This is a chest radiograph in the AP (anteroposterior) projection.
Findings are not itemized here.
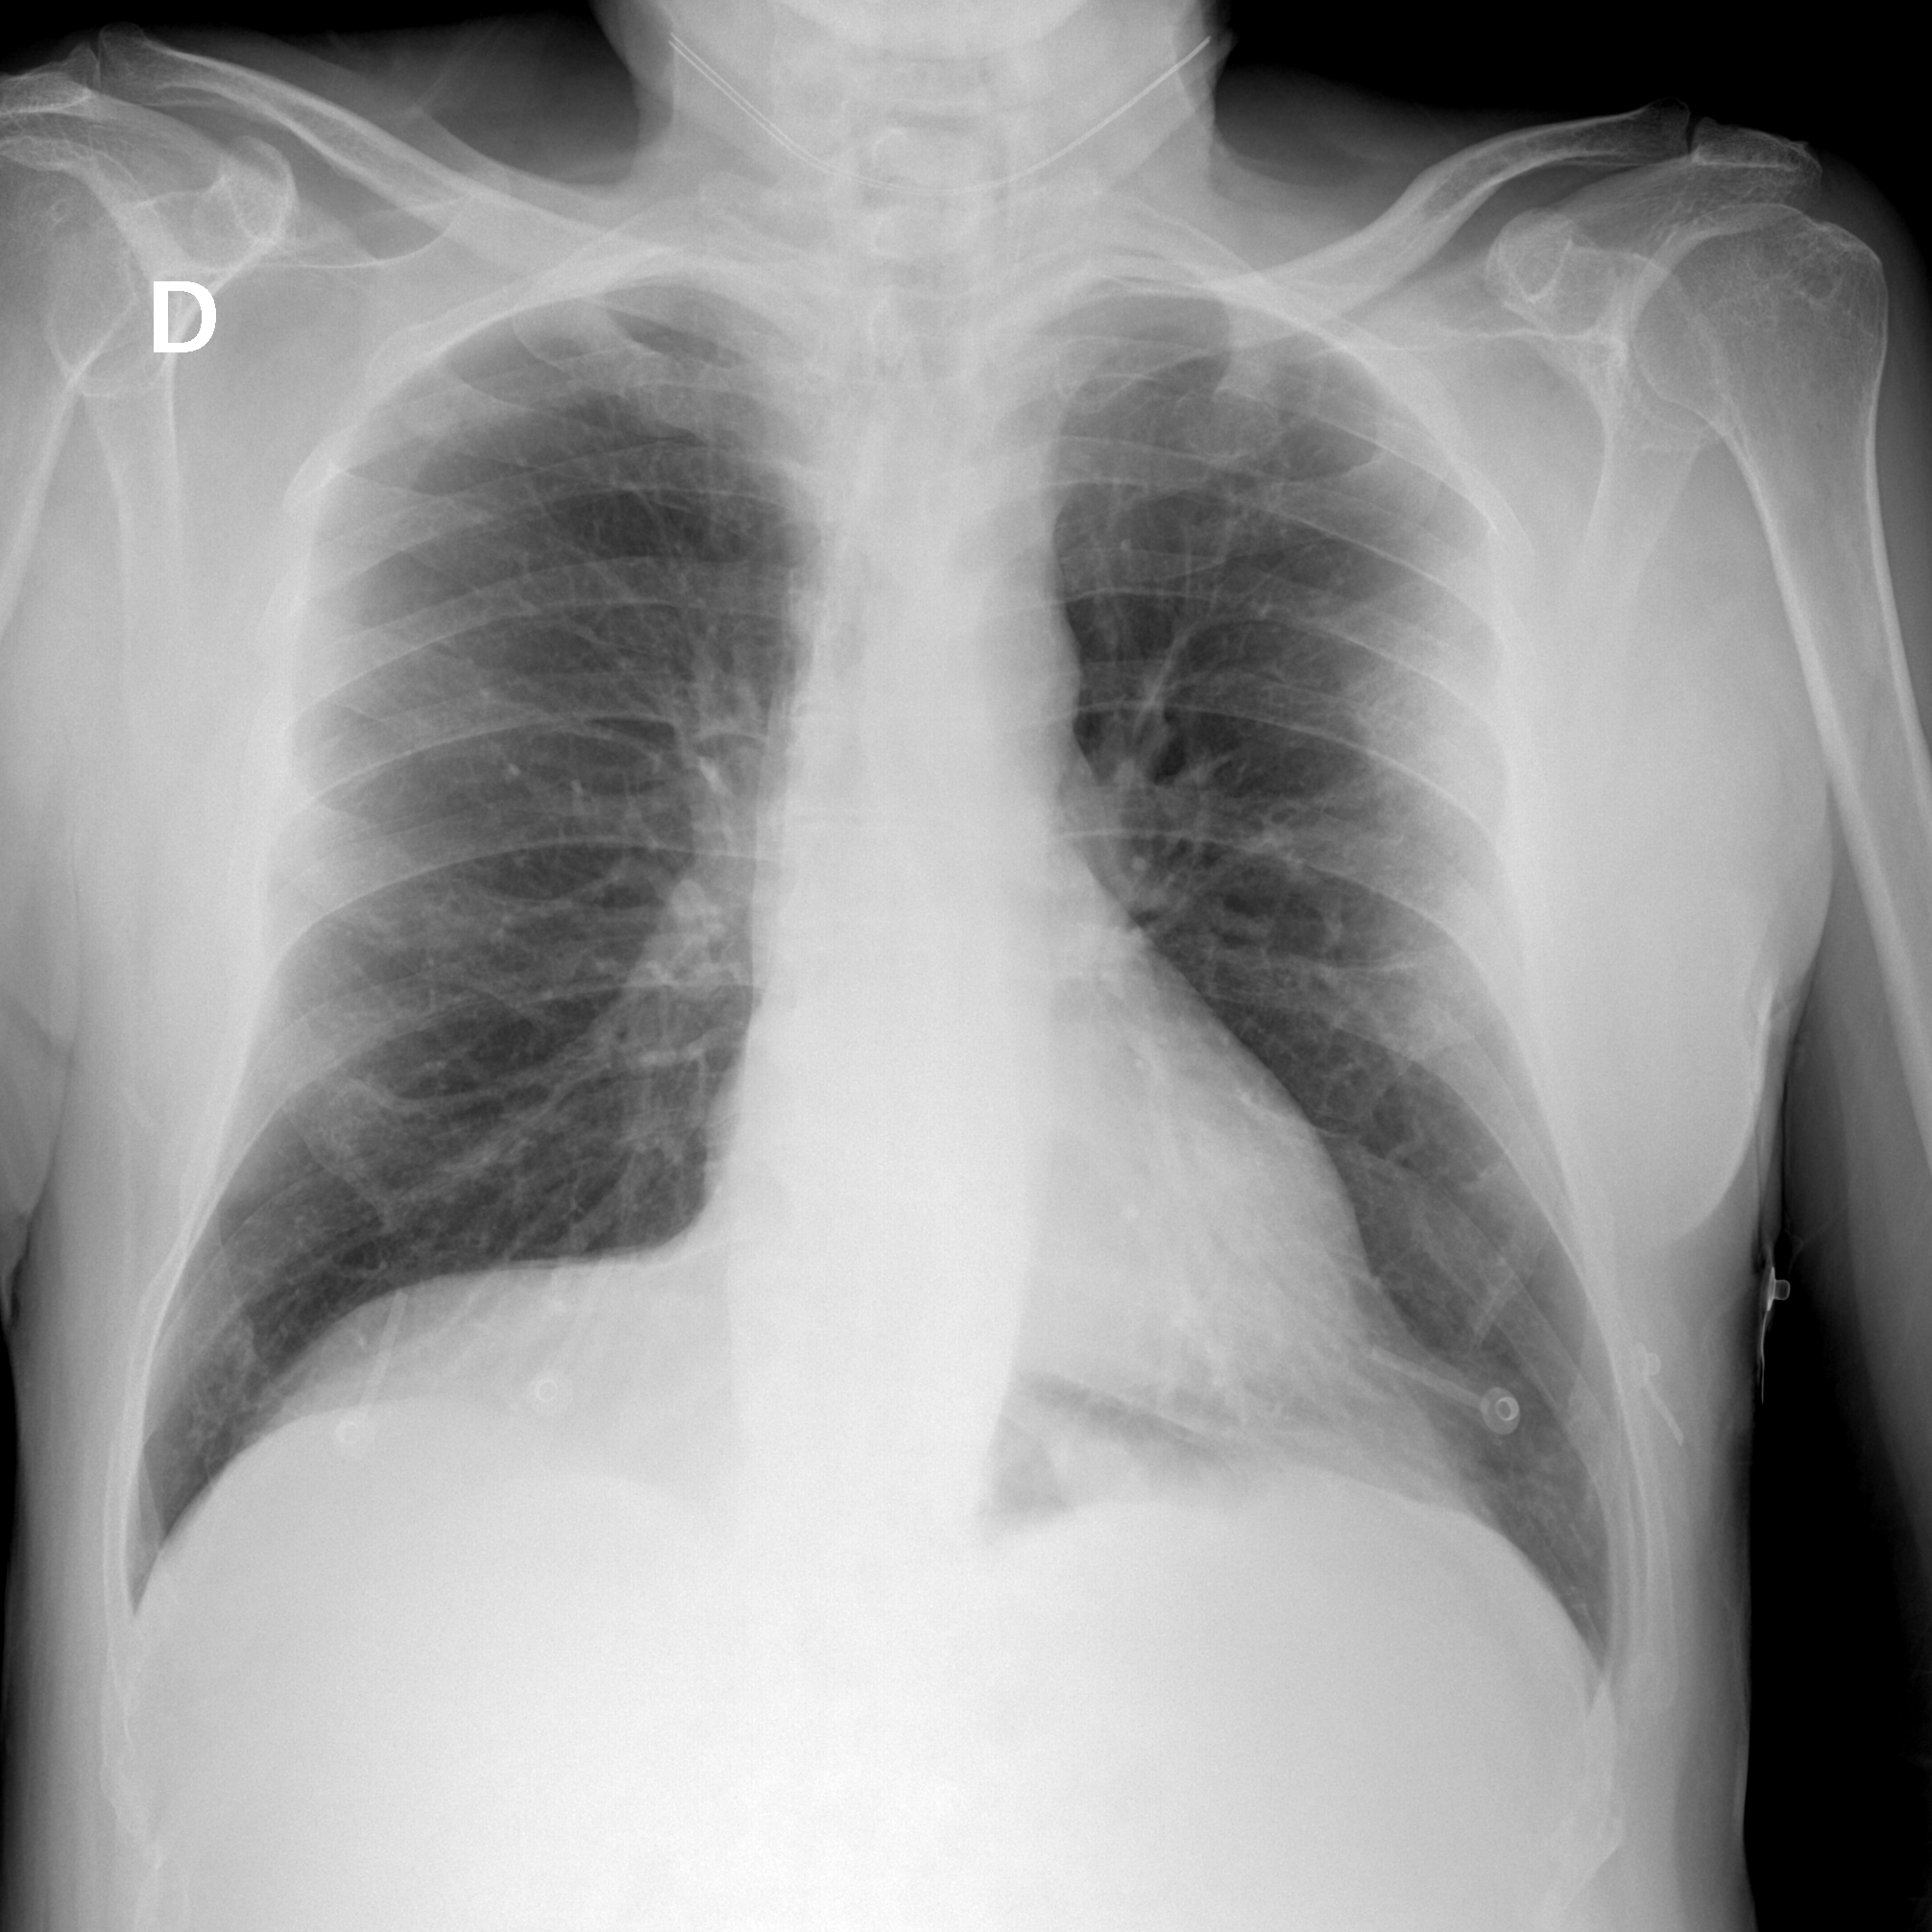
{"sars_cov_2_swab": "positive"}